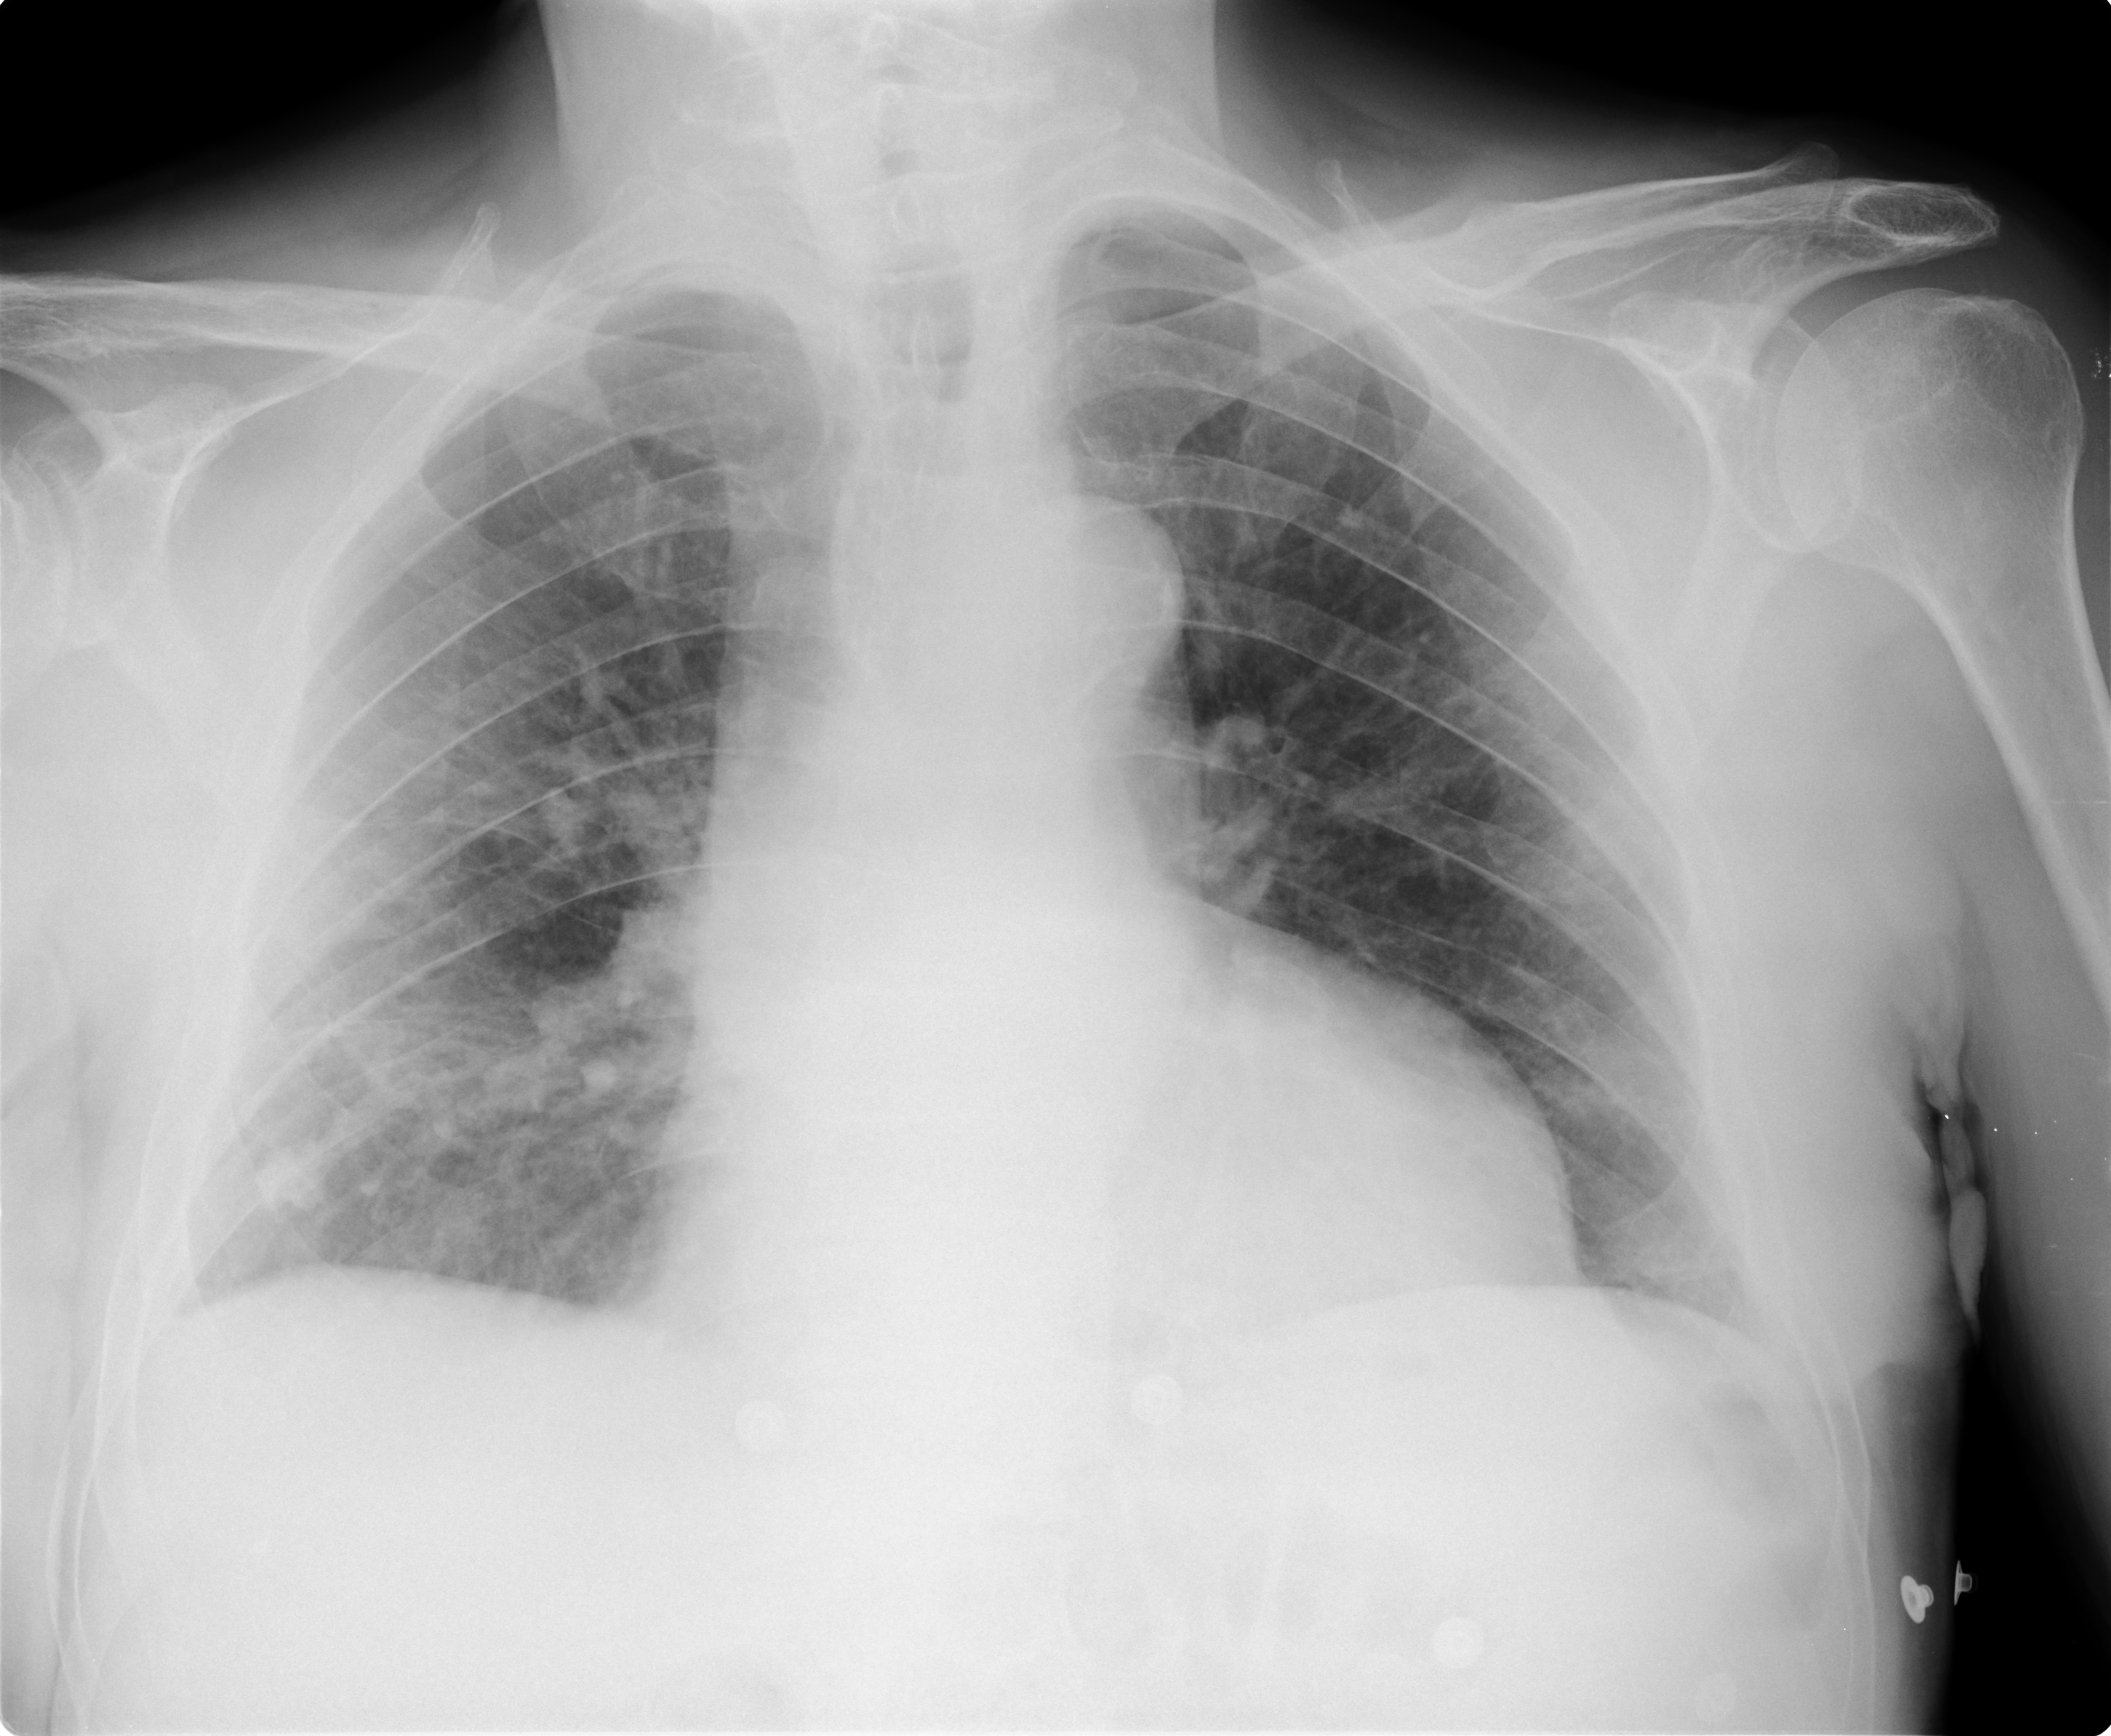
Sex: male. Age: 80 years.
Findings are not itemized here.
Examination: chest radiograph.
On radiologist review, at least one radiological finding was present.
The patient tested positive for COVID-19 on a nasopharyngeal swab.